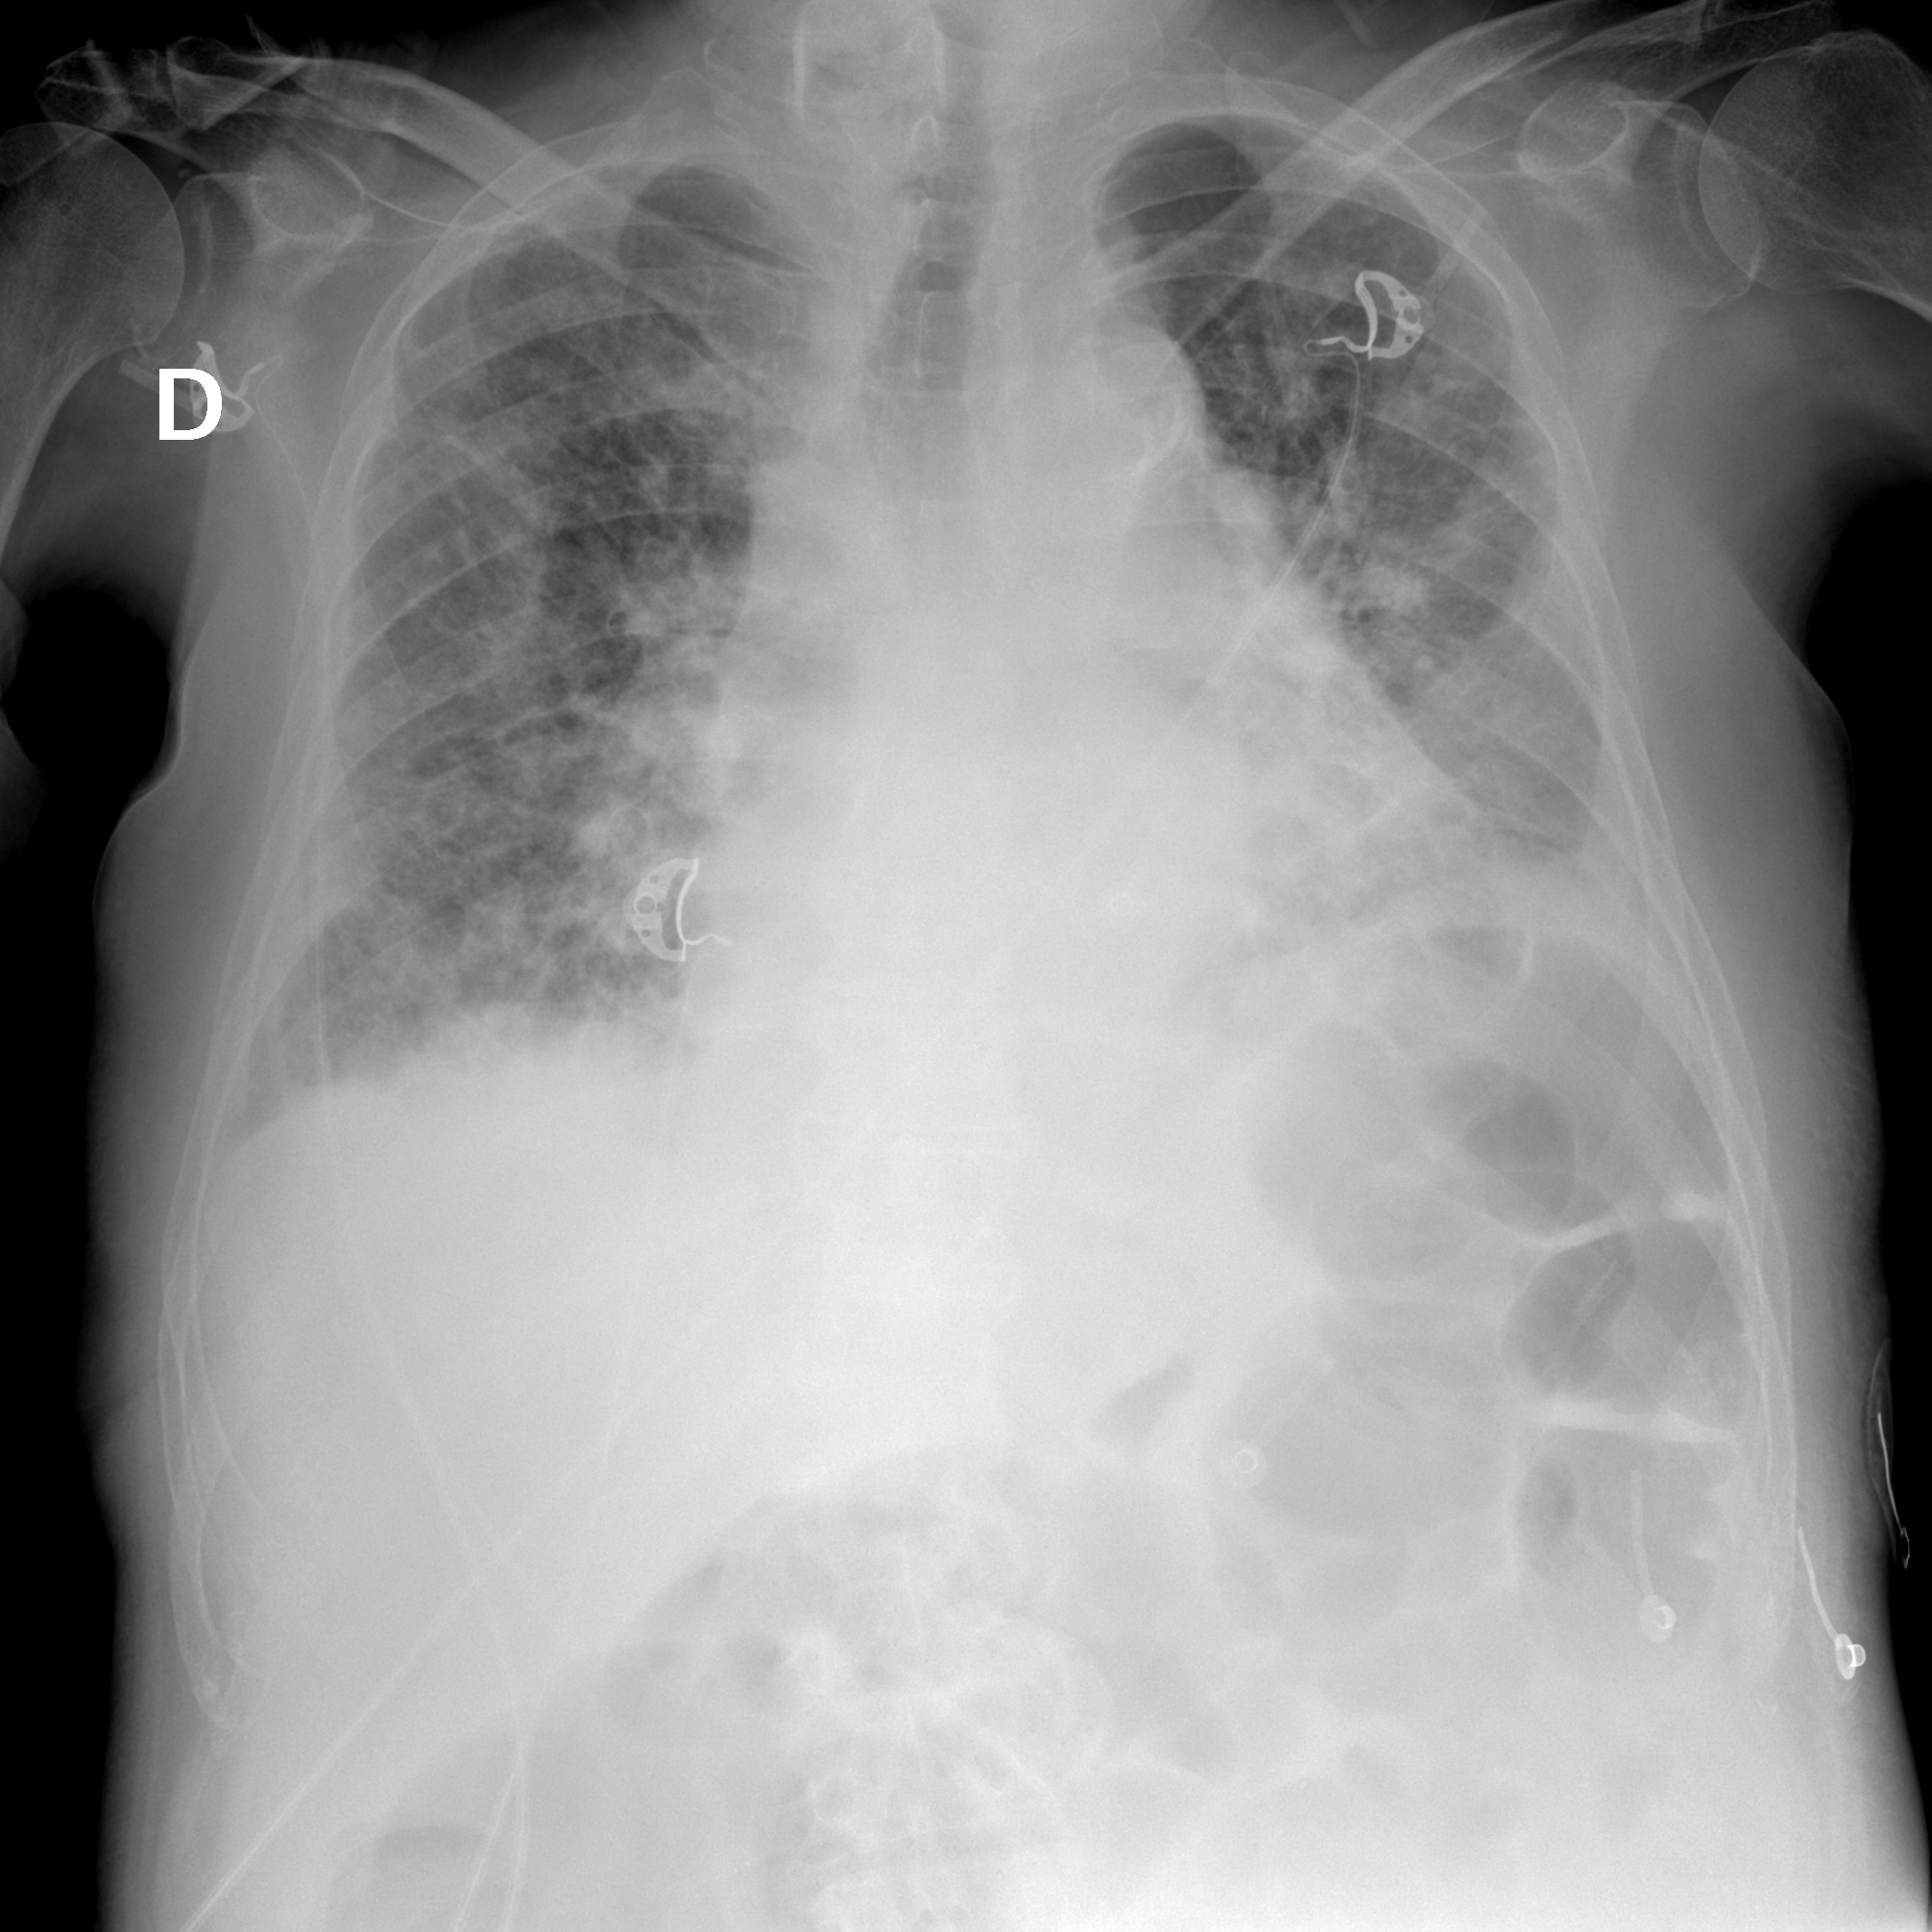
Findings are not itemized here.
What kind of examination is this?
Chest radiograph, anteroposterior (AP) view.
The nasopharyngeal swab was positive for SARS-CoV-2.